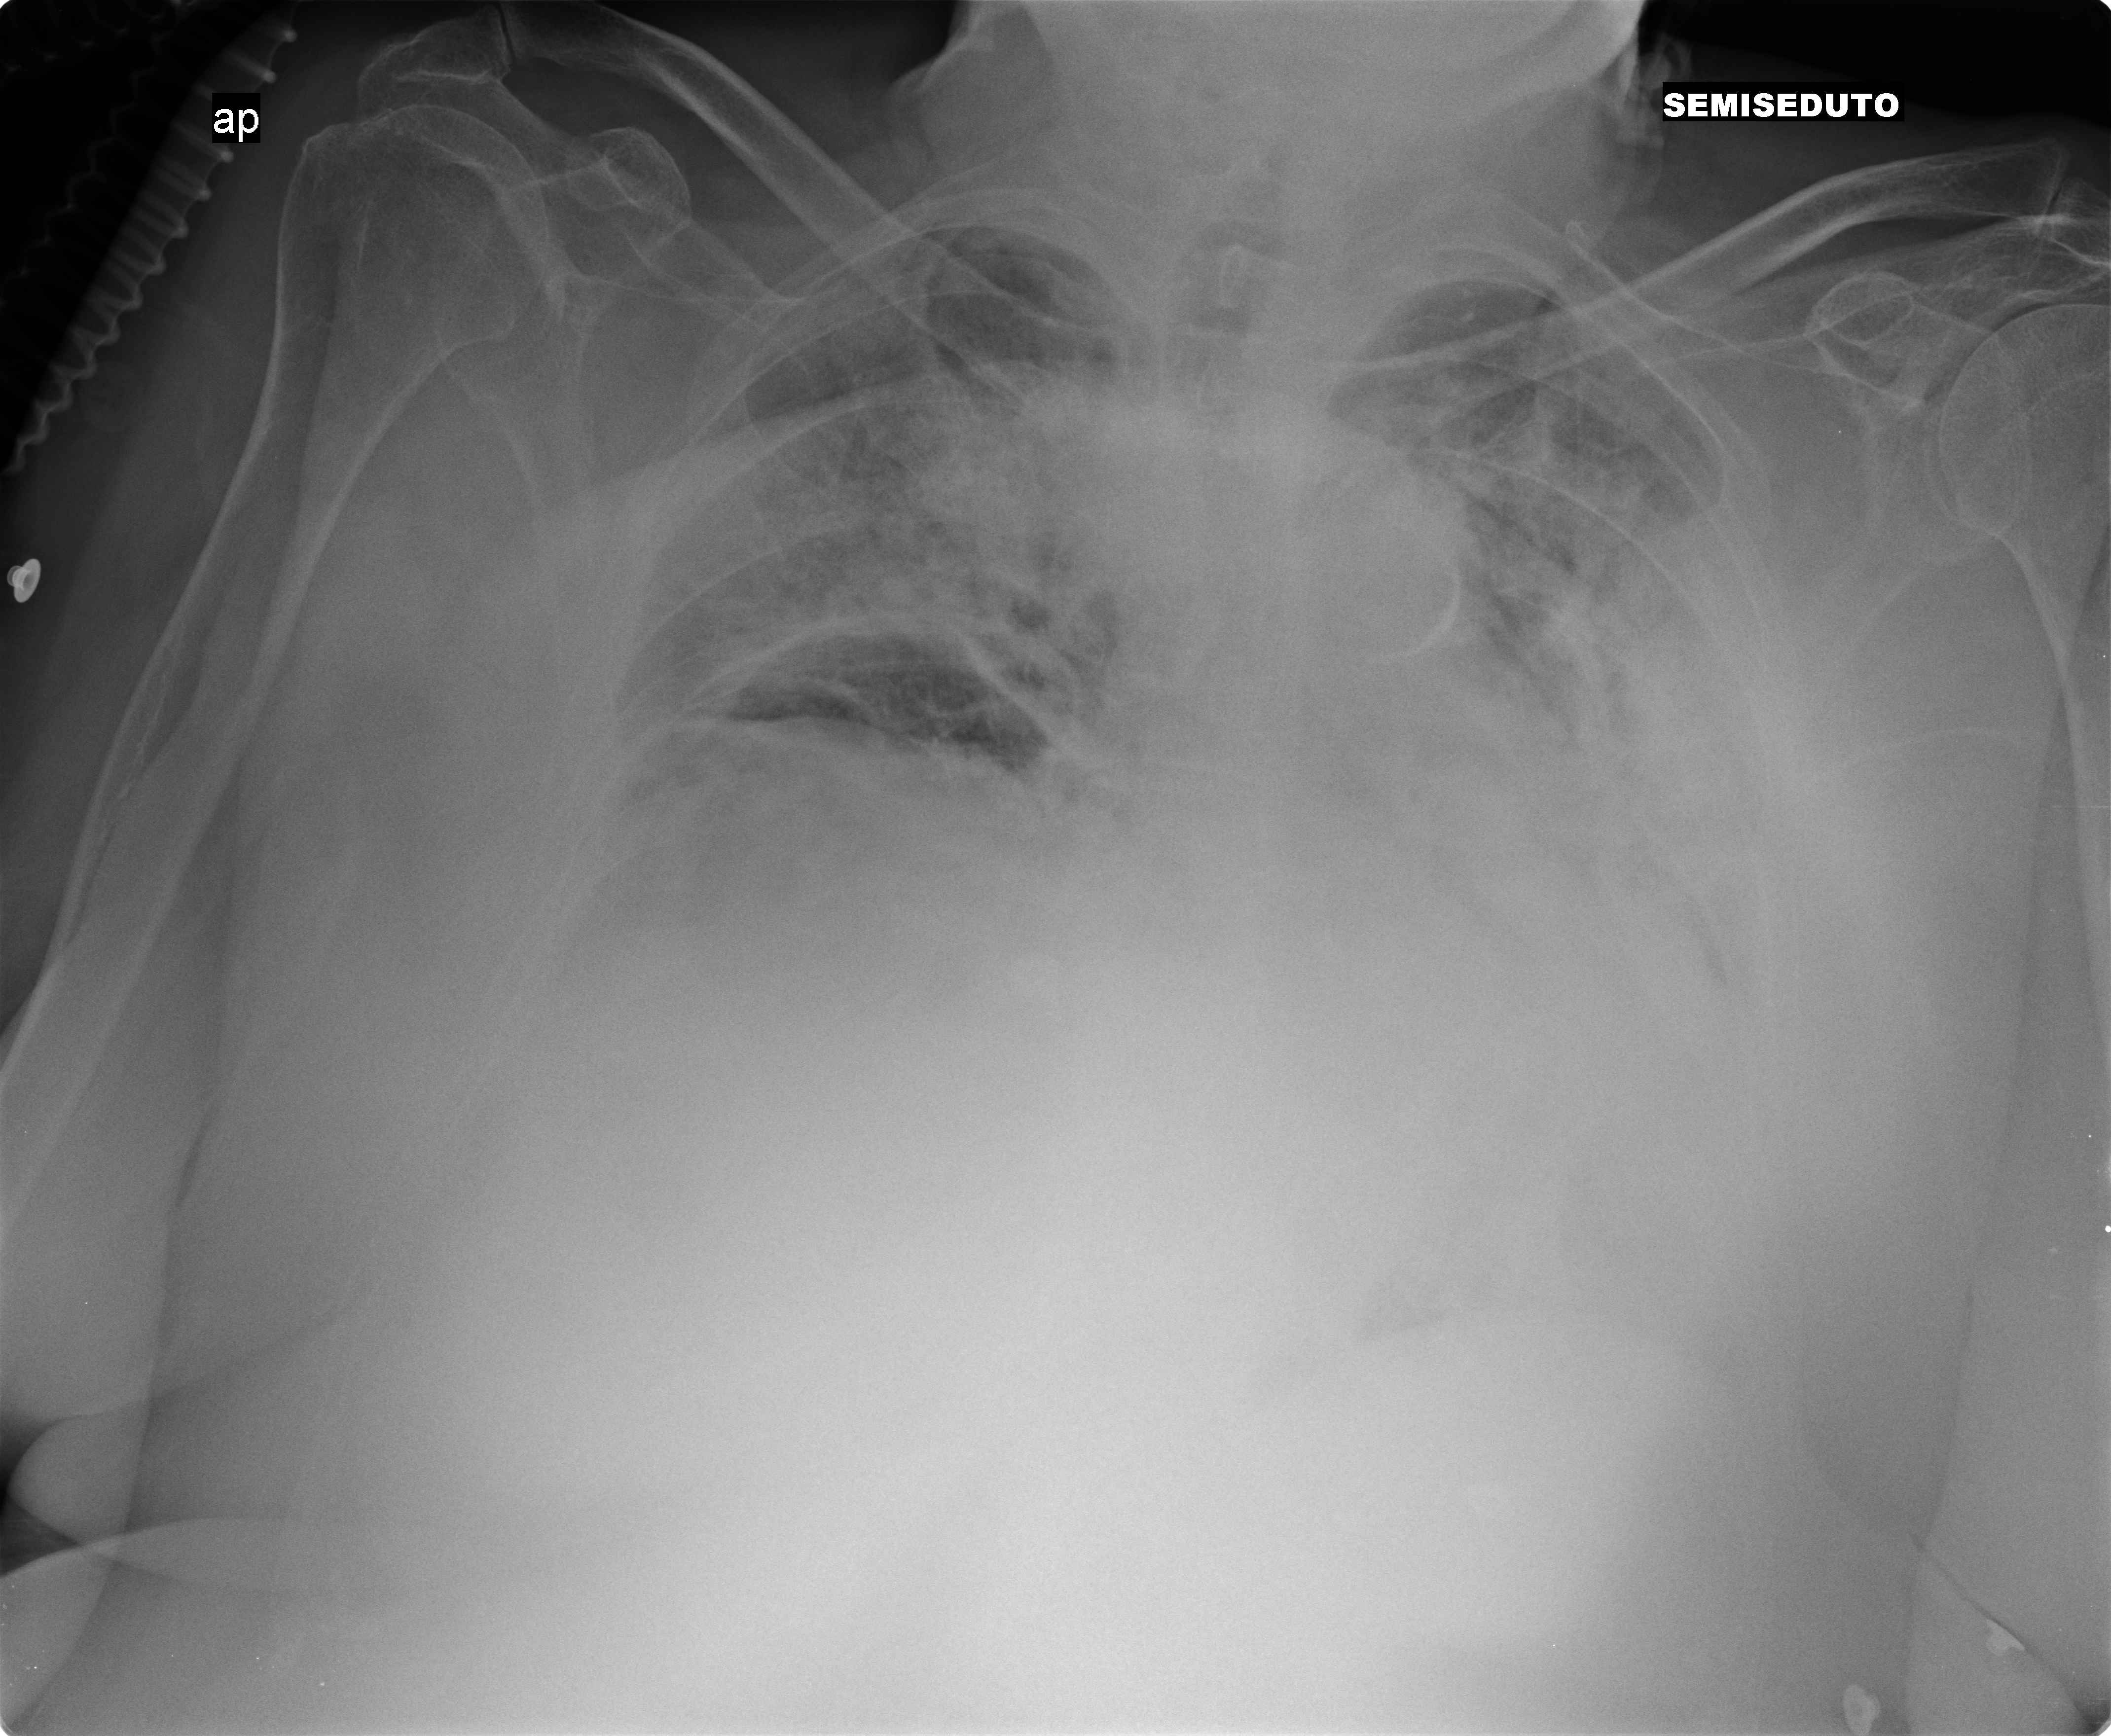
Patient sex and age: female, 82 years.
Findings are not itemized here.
This is a radiograph of the chest.
LABORATORY (SARS-CoV-2, nasopharyngeal swab):
Positive.